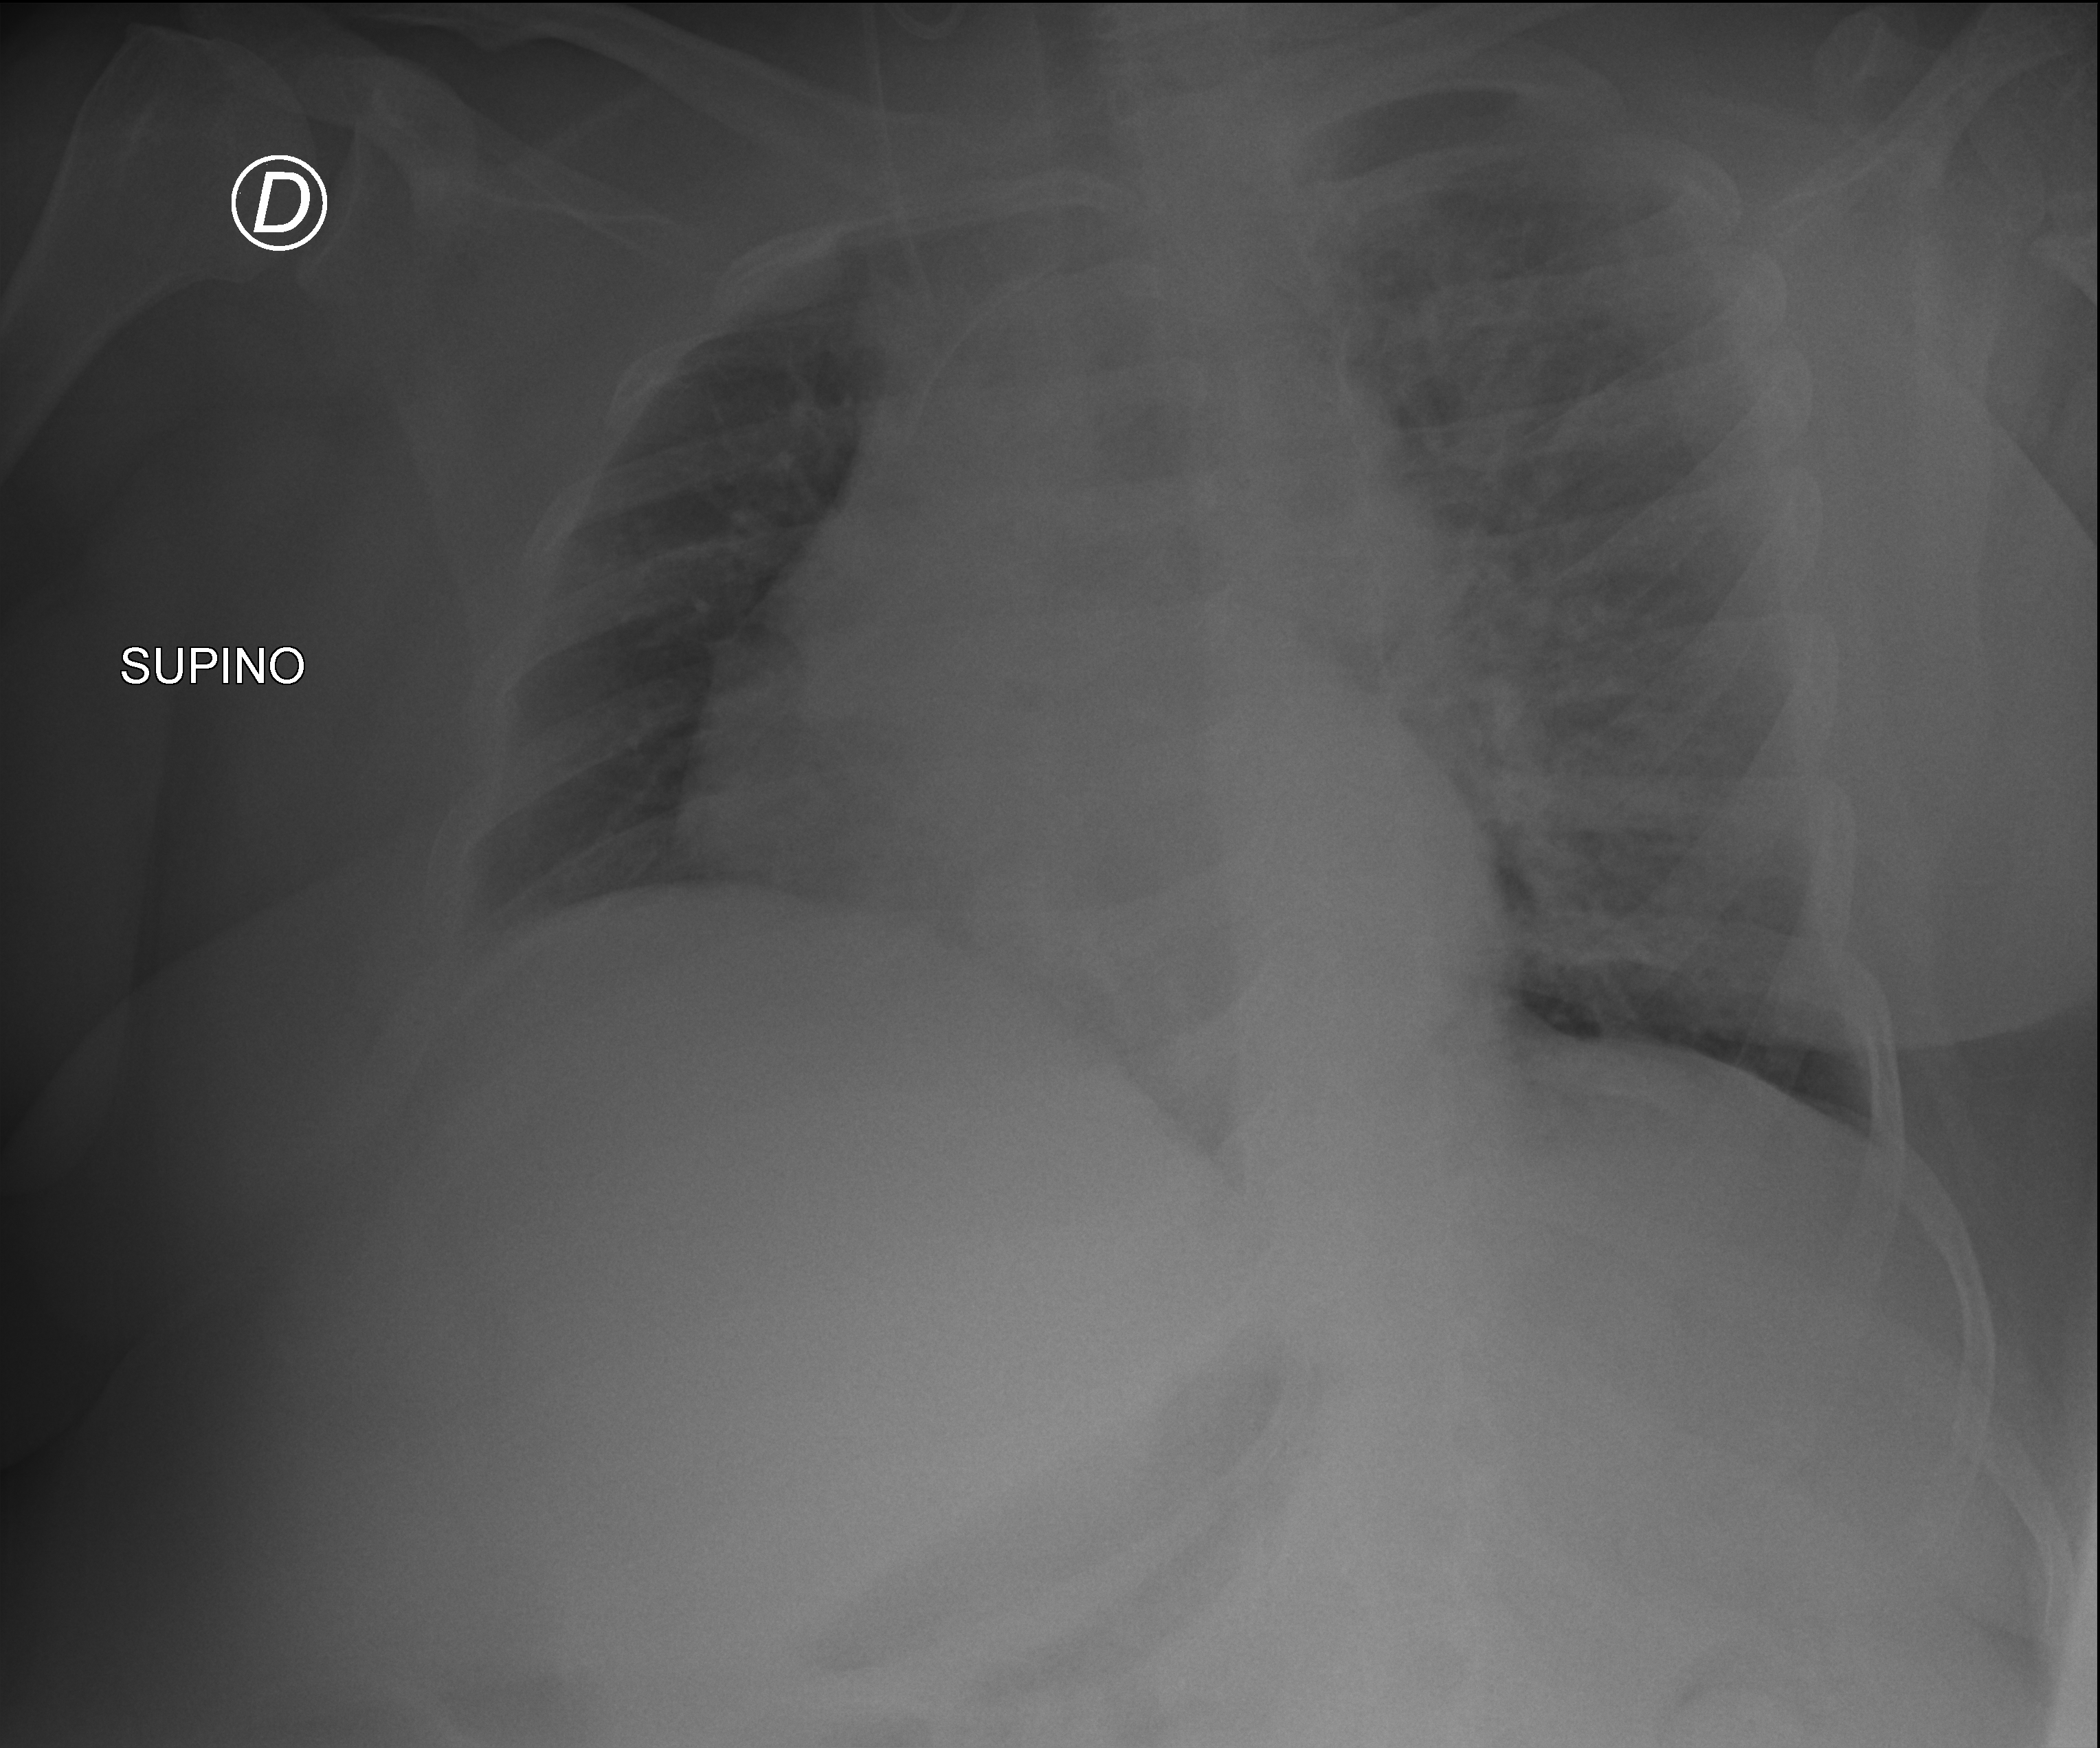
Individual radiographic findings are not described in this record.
Examination: chest X-ray
Projection: AP (anteroposterior)
COVID-19 swab: negative (virus not detected)
Recorded assessment: abnormal (finding recorded)